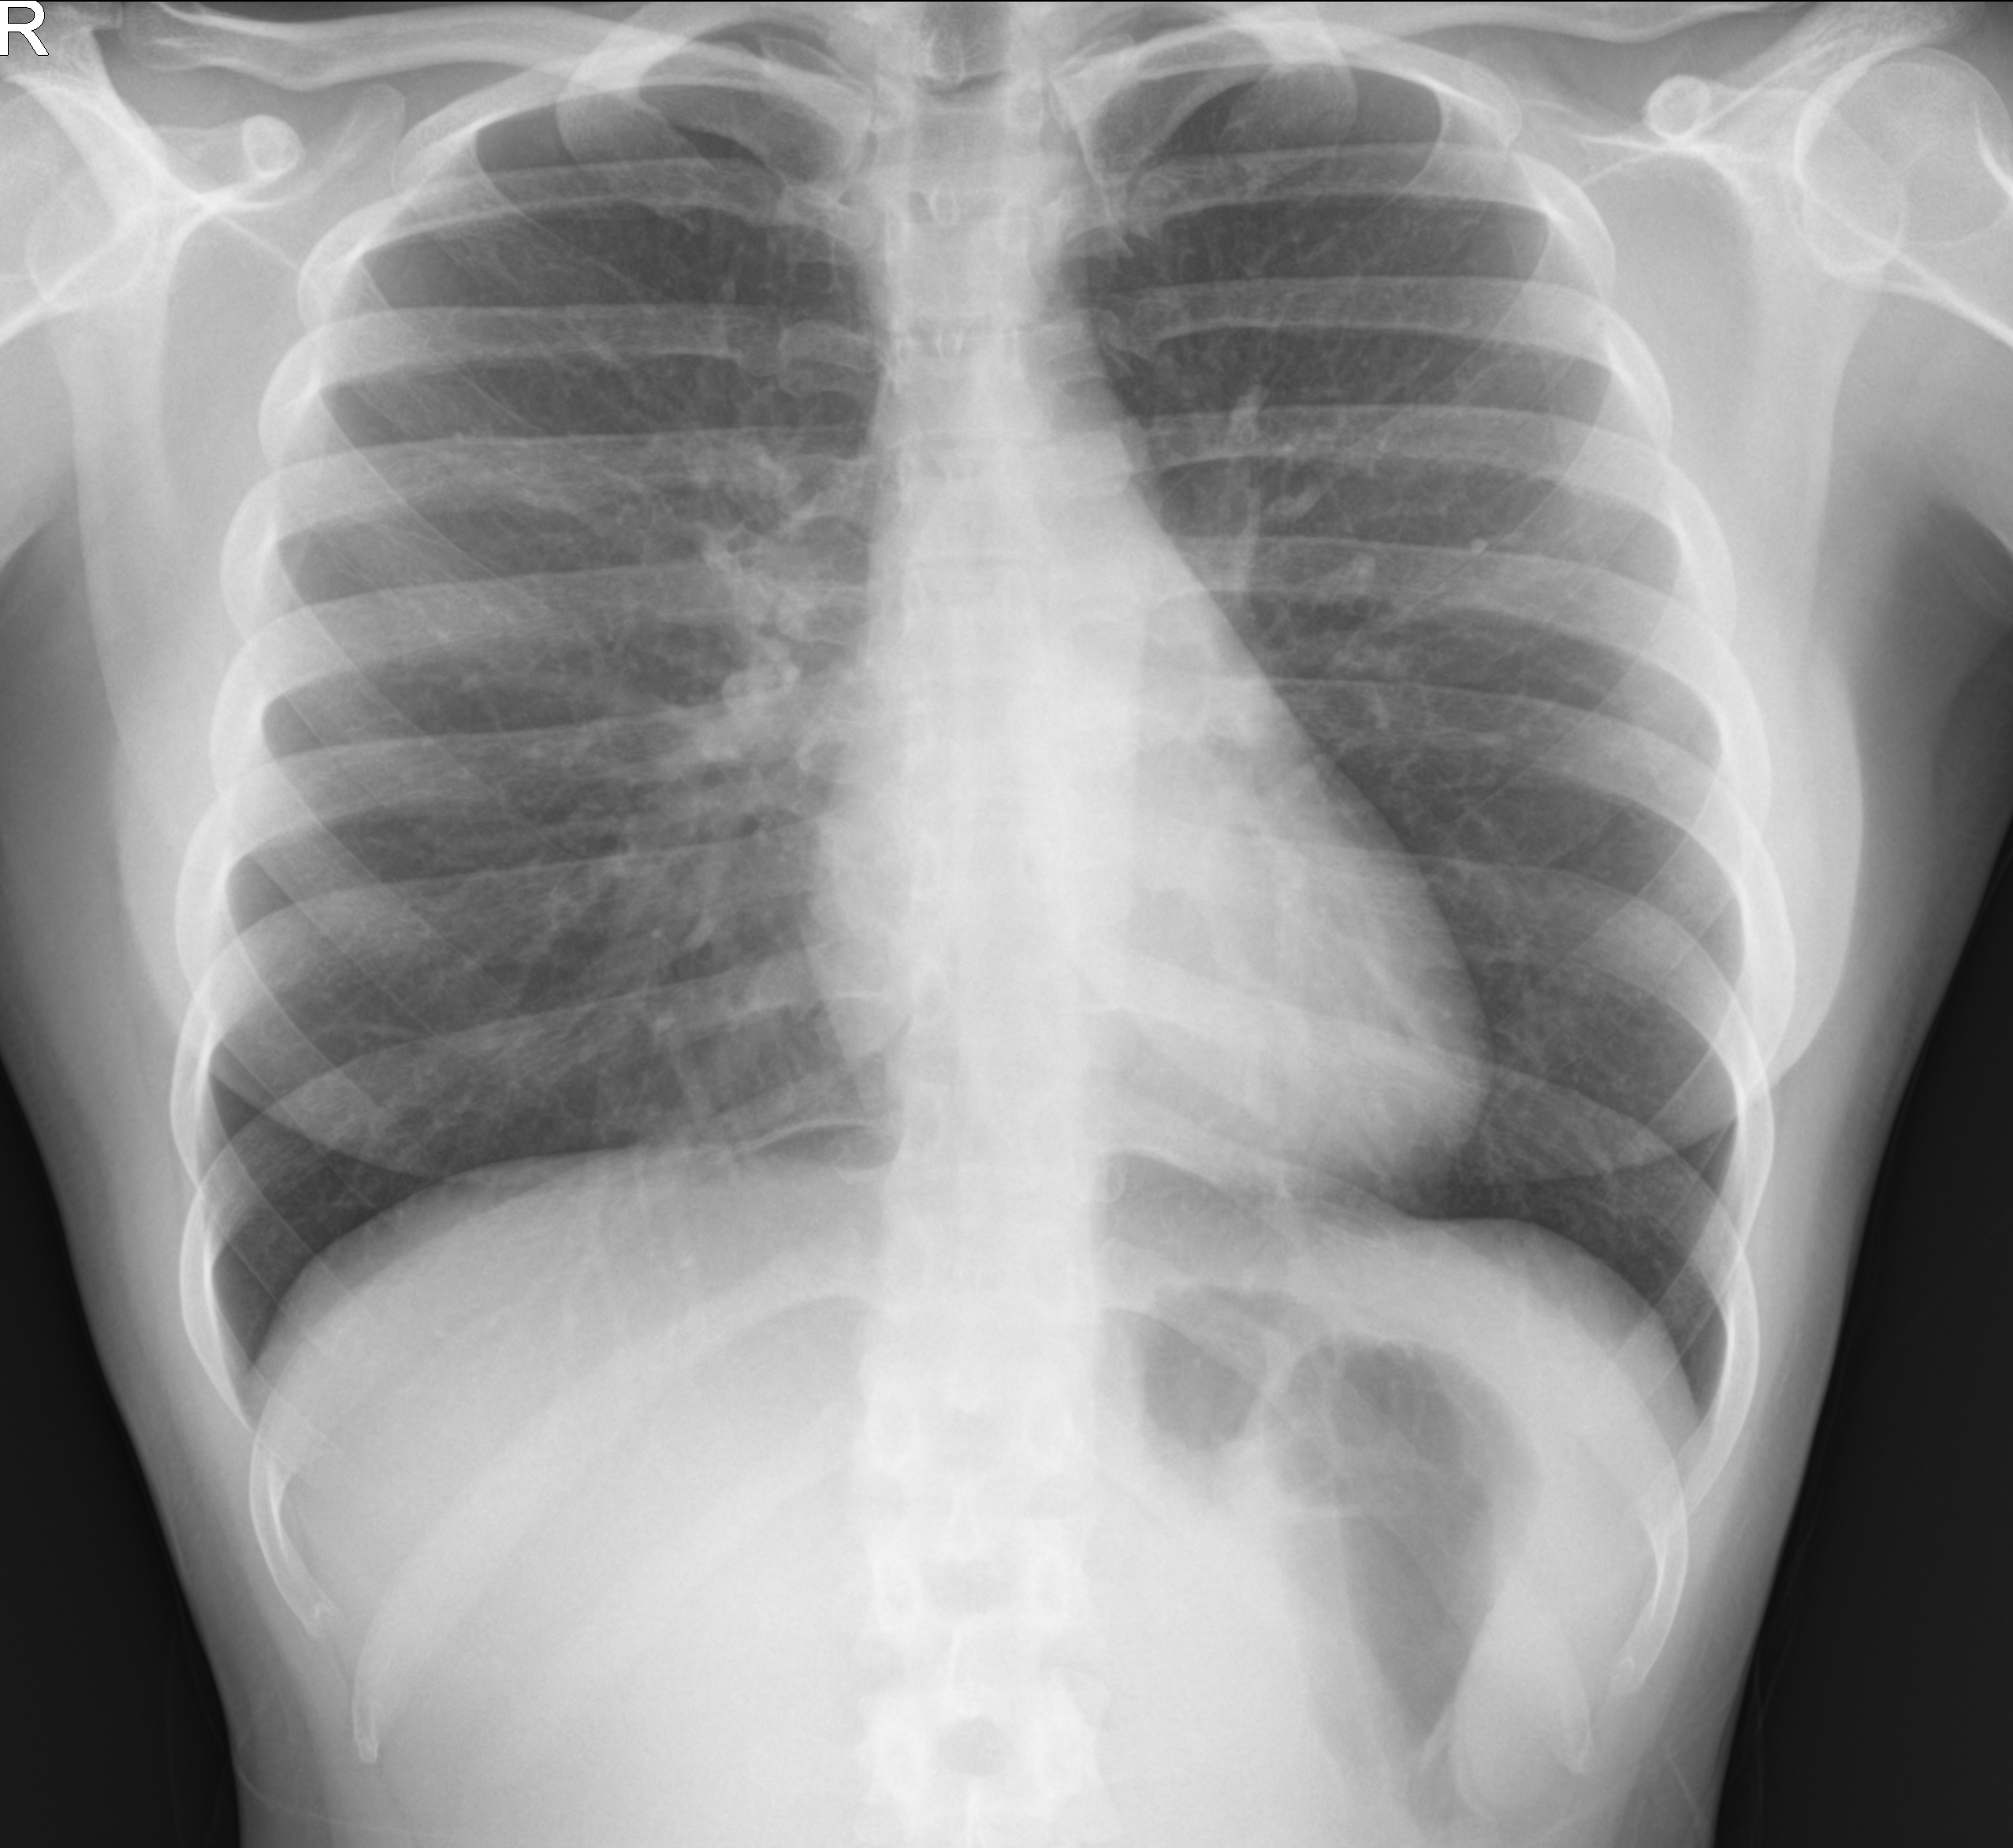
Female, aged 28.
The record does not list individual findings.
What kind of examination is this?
Plain film of the chest.
Laboratory testing of a nasopharyngeal swab was positive for SARS-CoV-2.